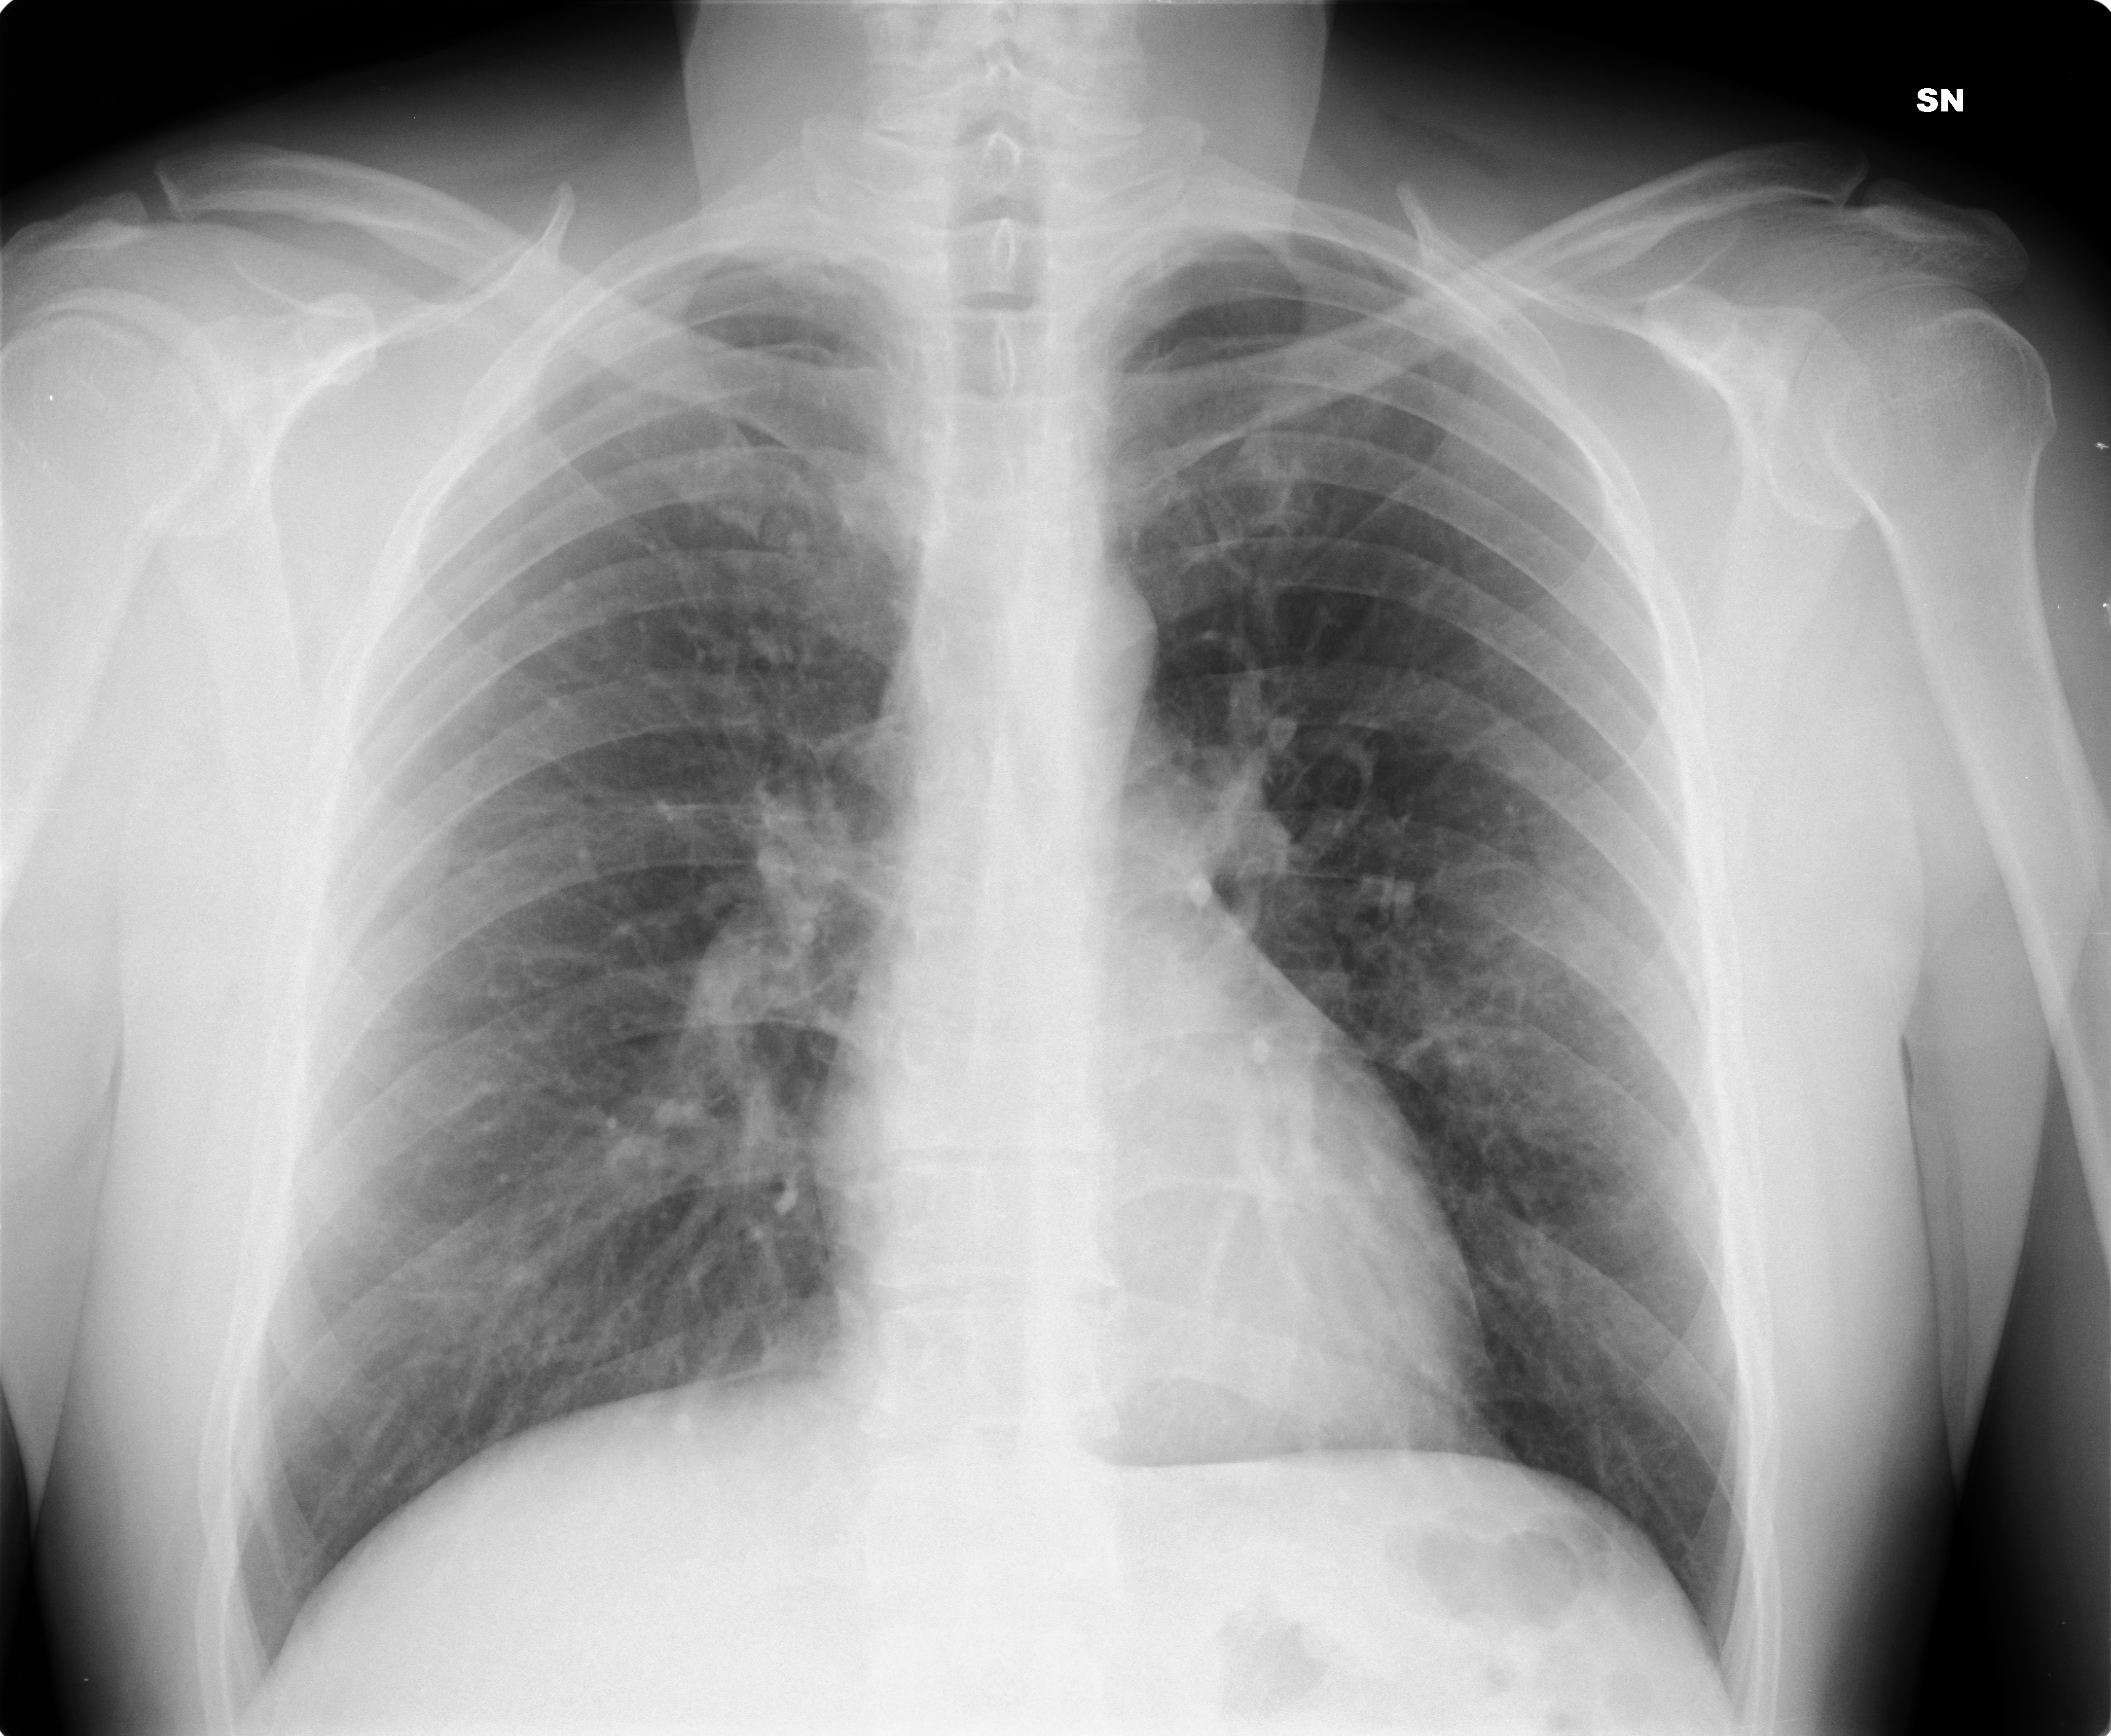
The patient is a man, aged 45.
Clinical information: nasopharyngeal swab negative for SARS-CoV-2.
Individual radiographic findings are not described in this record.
Chest X-ray.
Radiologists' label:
No apparent lung finding recorded.